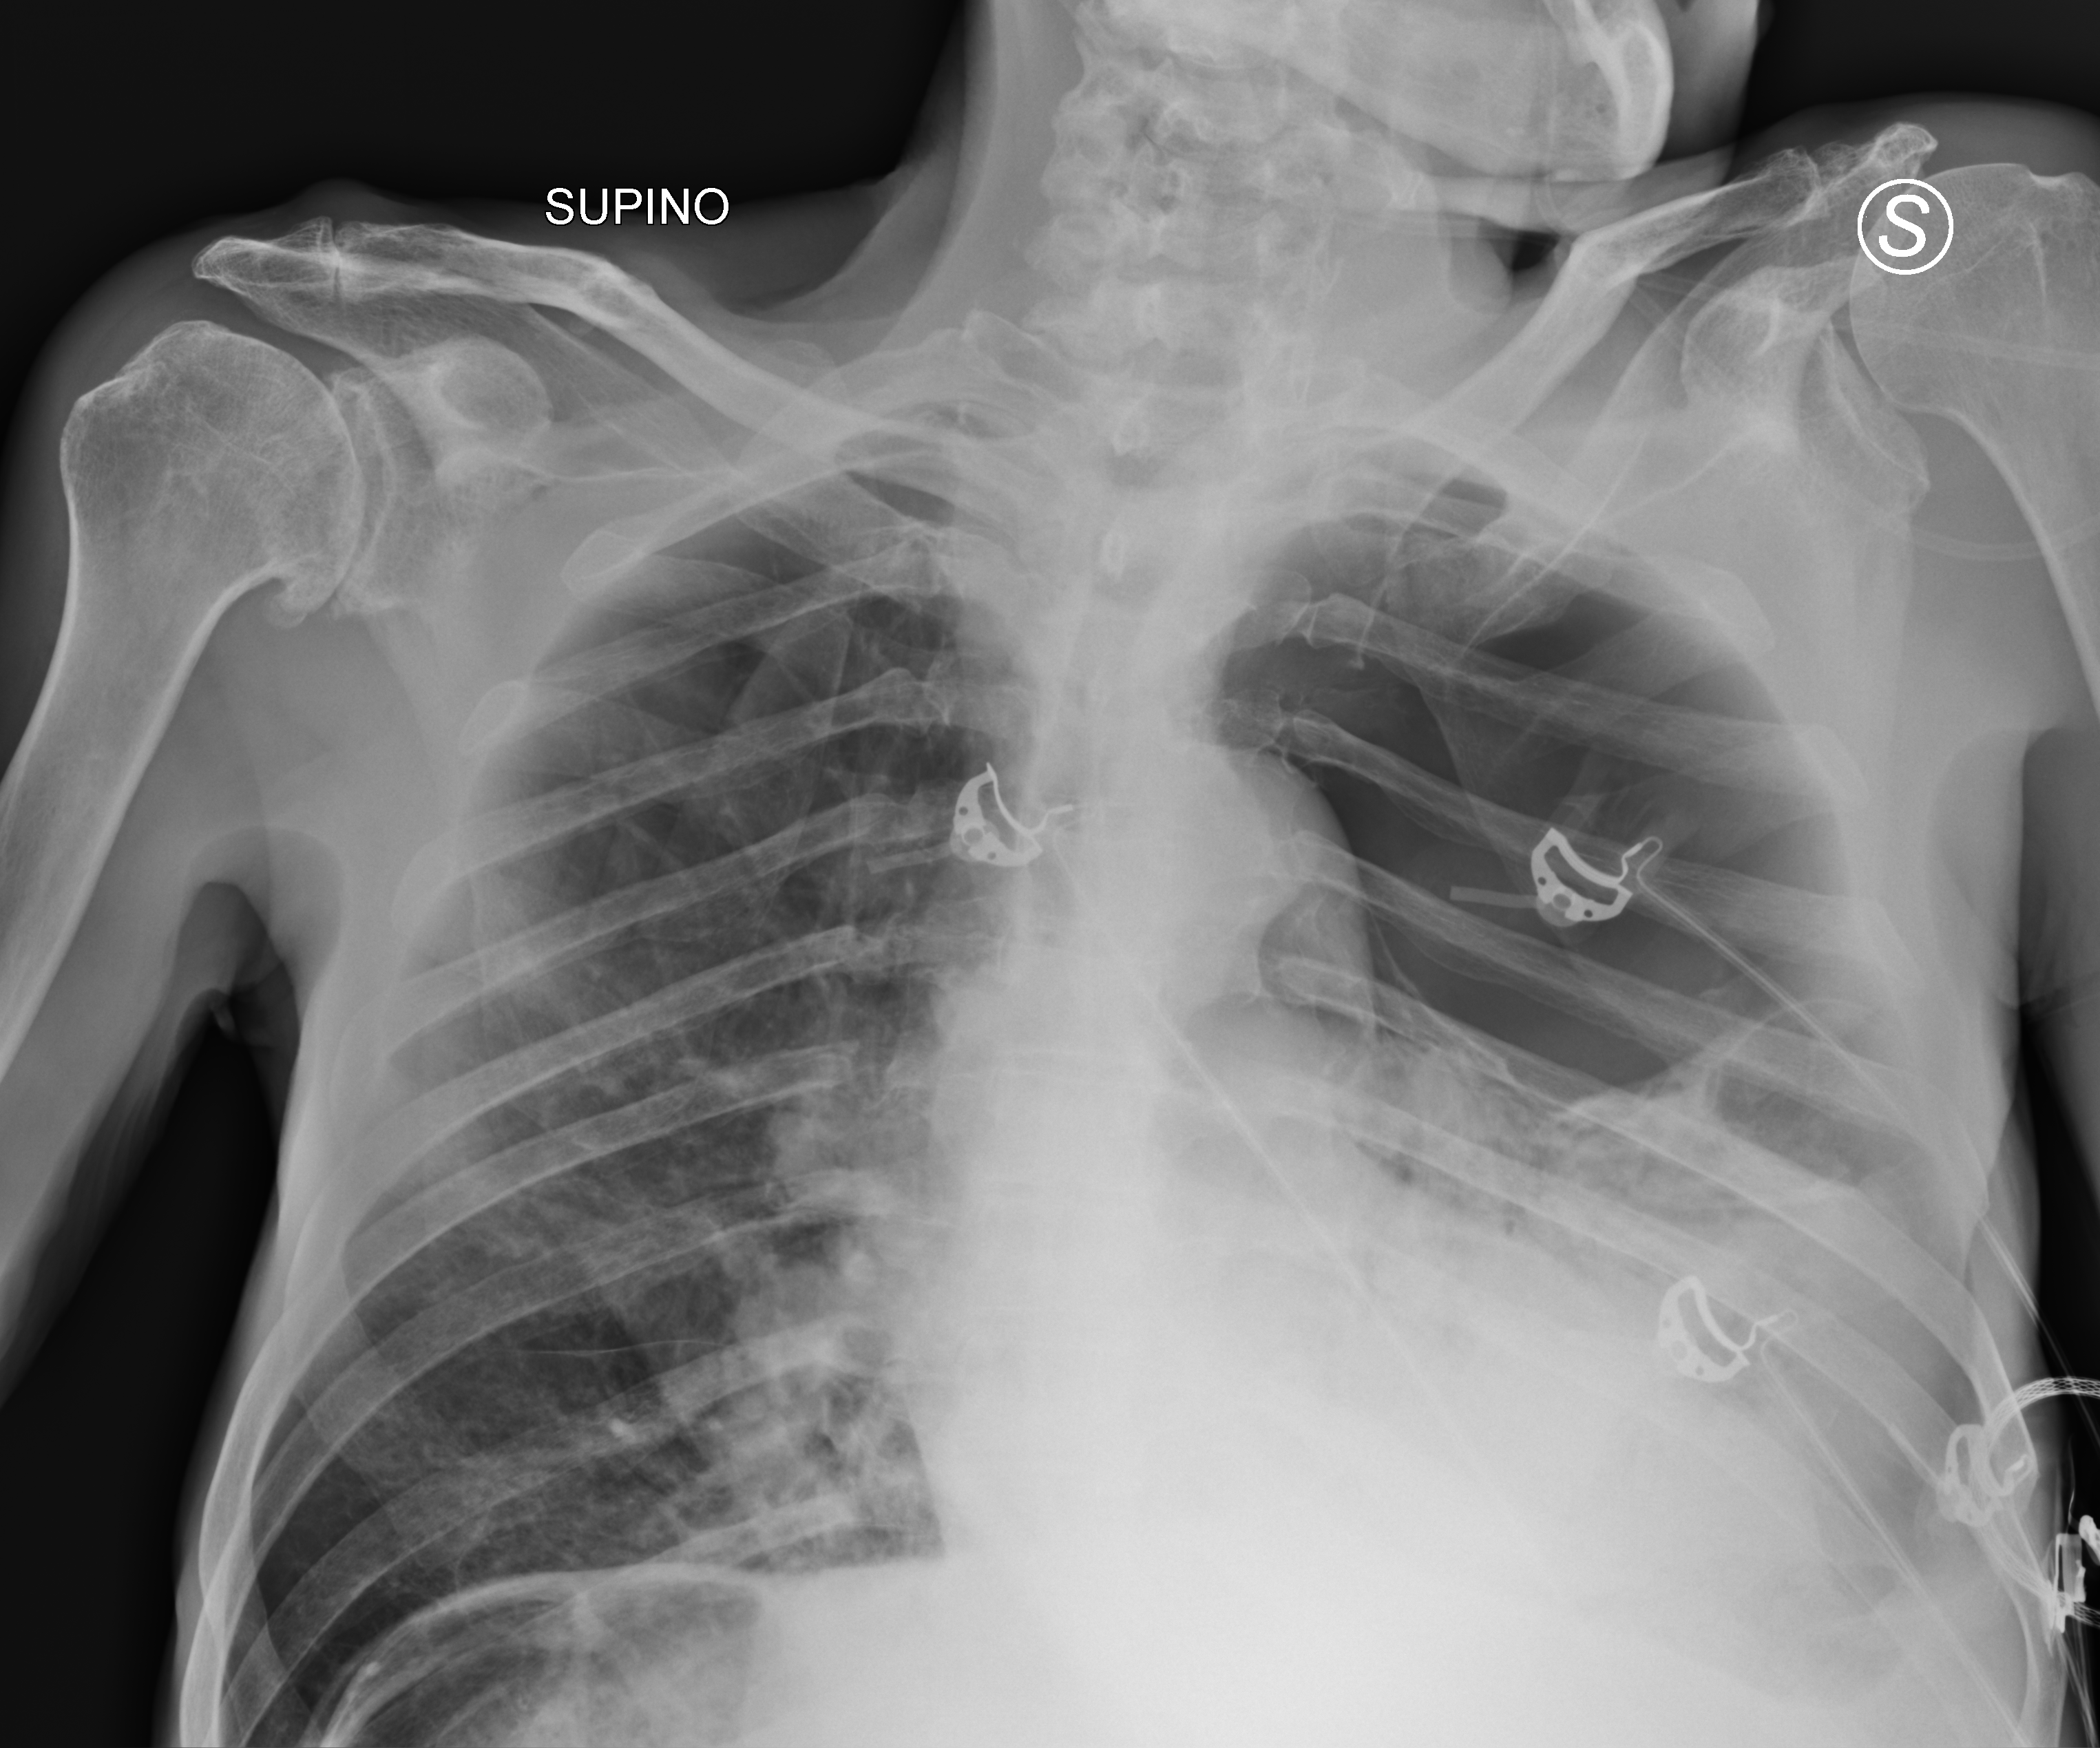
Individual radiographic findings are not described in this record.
Radiograph of the thorax, AP projection.
A nasopharyngeal swab did not detect SARS-CoV-2 in this patient.
The examination was labelled abnormal.